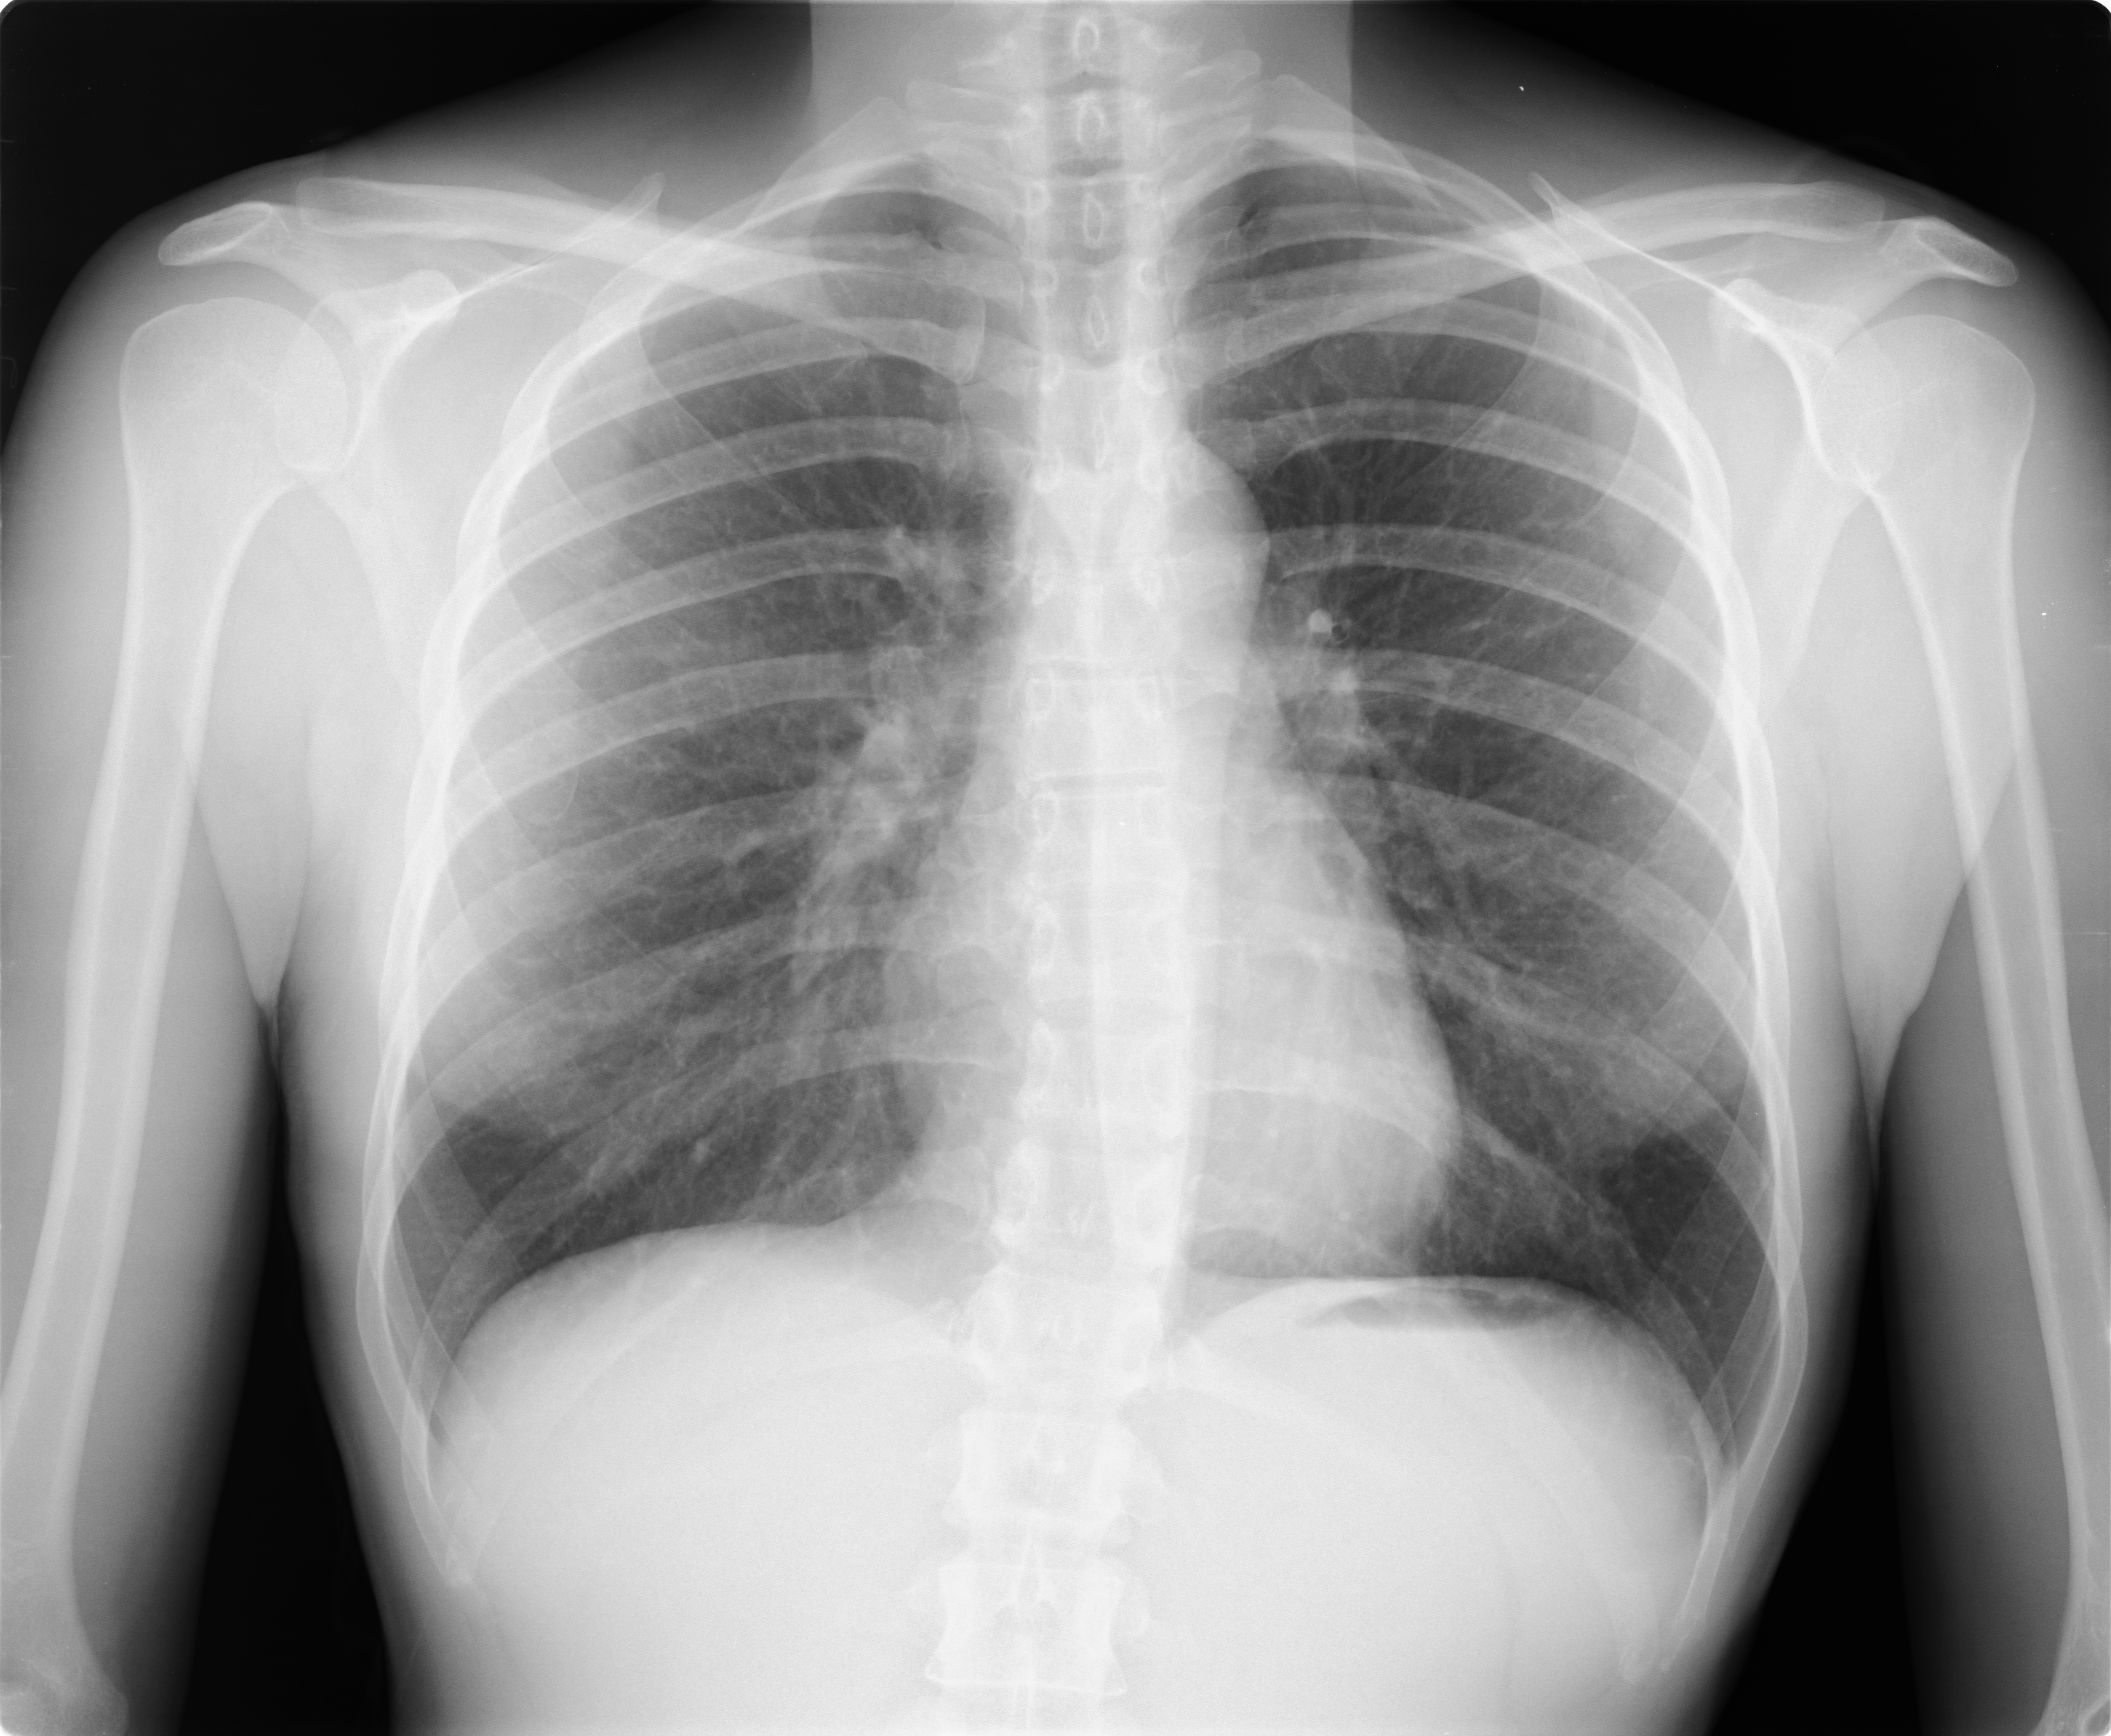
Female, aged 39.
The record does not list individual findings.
Chest X-ray (CXR).
LABORATORY (SARS-CoV-2, nasopharyngeal swab):
Positive (virus detected).
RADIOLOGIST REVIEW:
No apparent lung pathology.